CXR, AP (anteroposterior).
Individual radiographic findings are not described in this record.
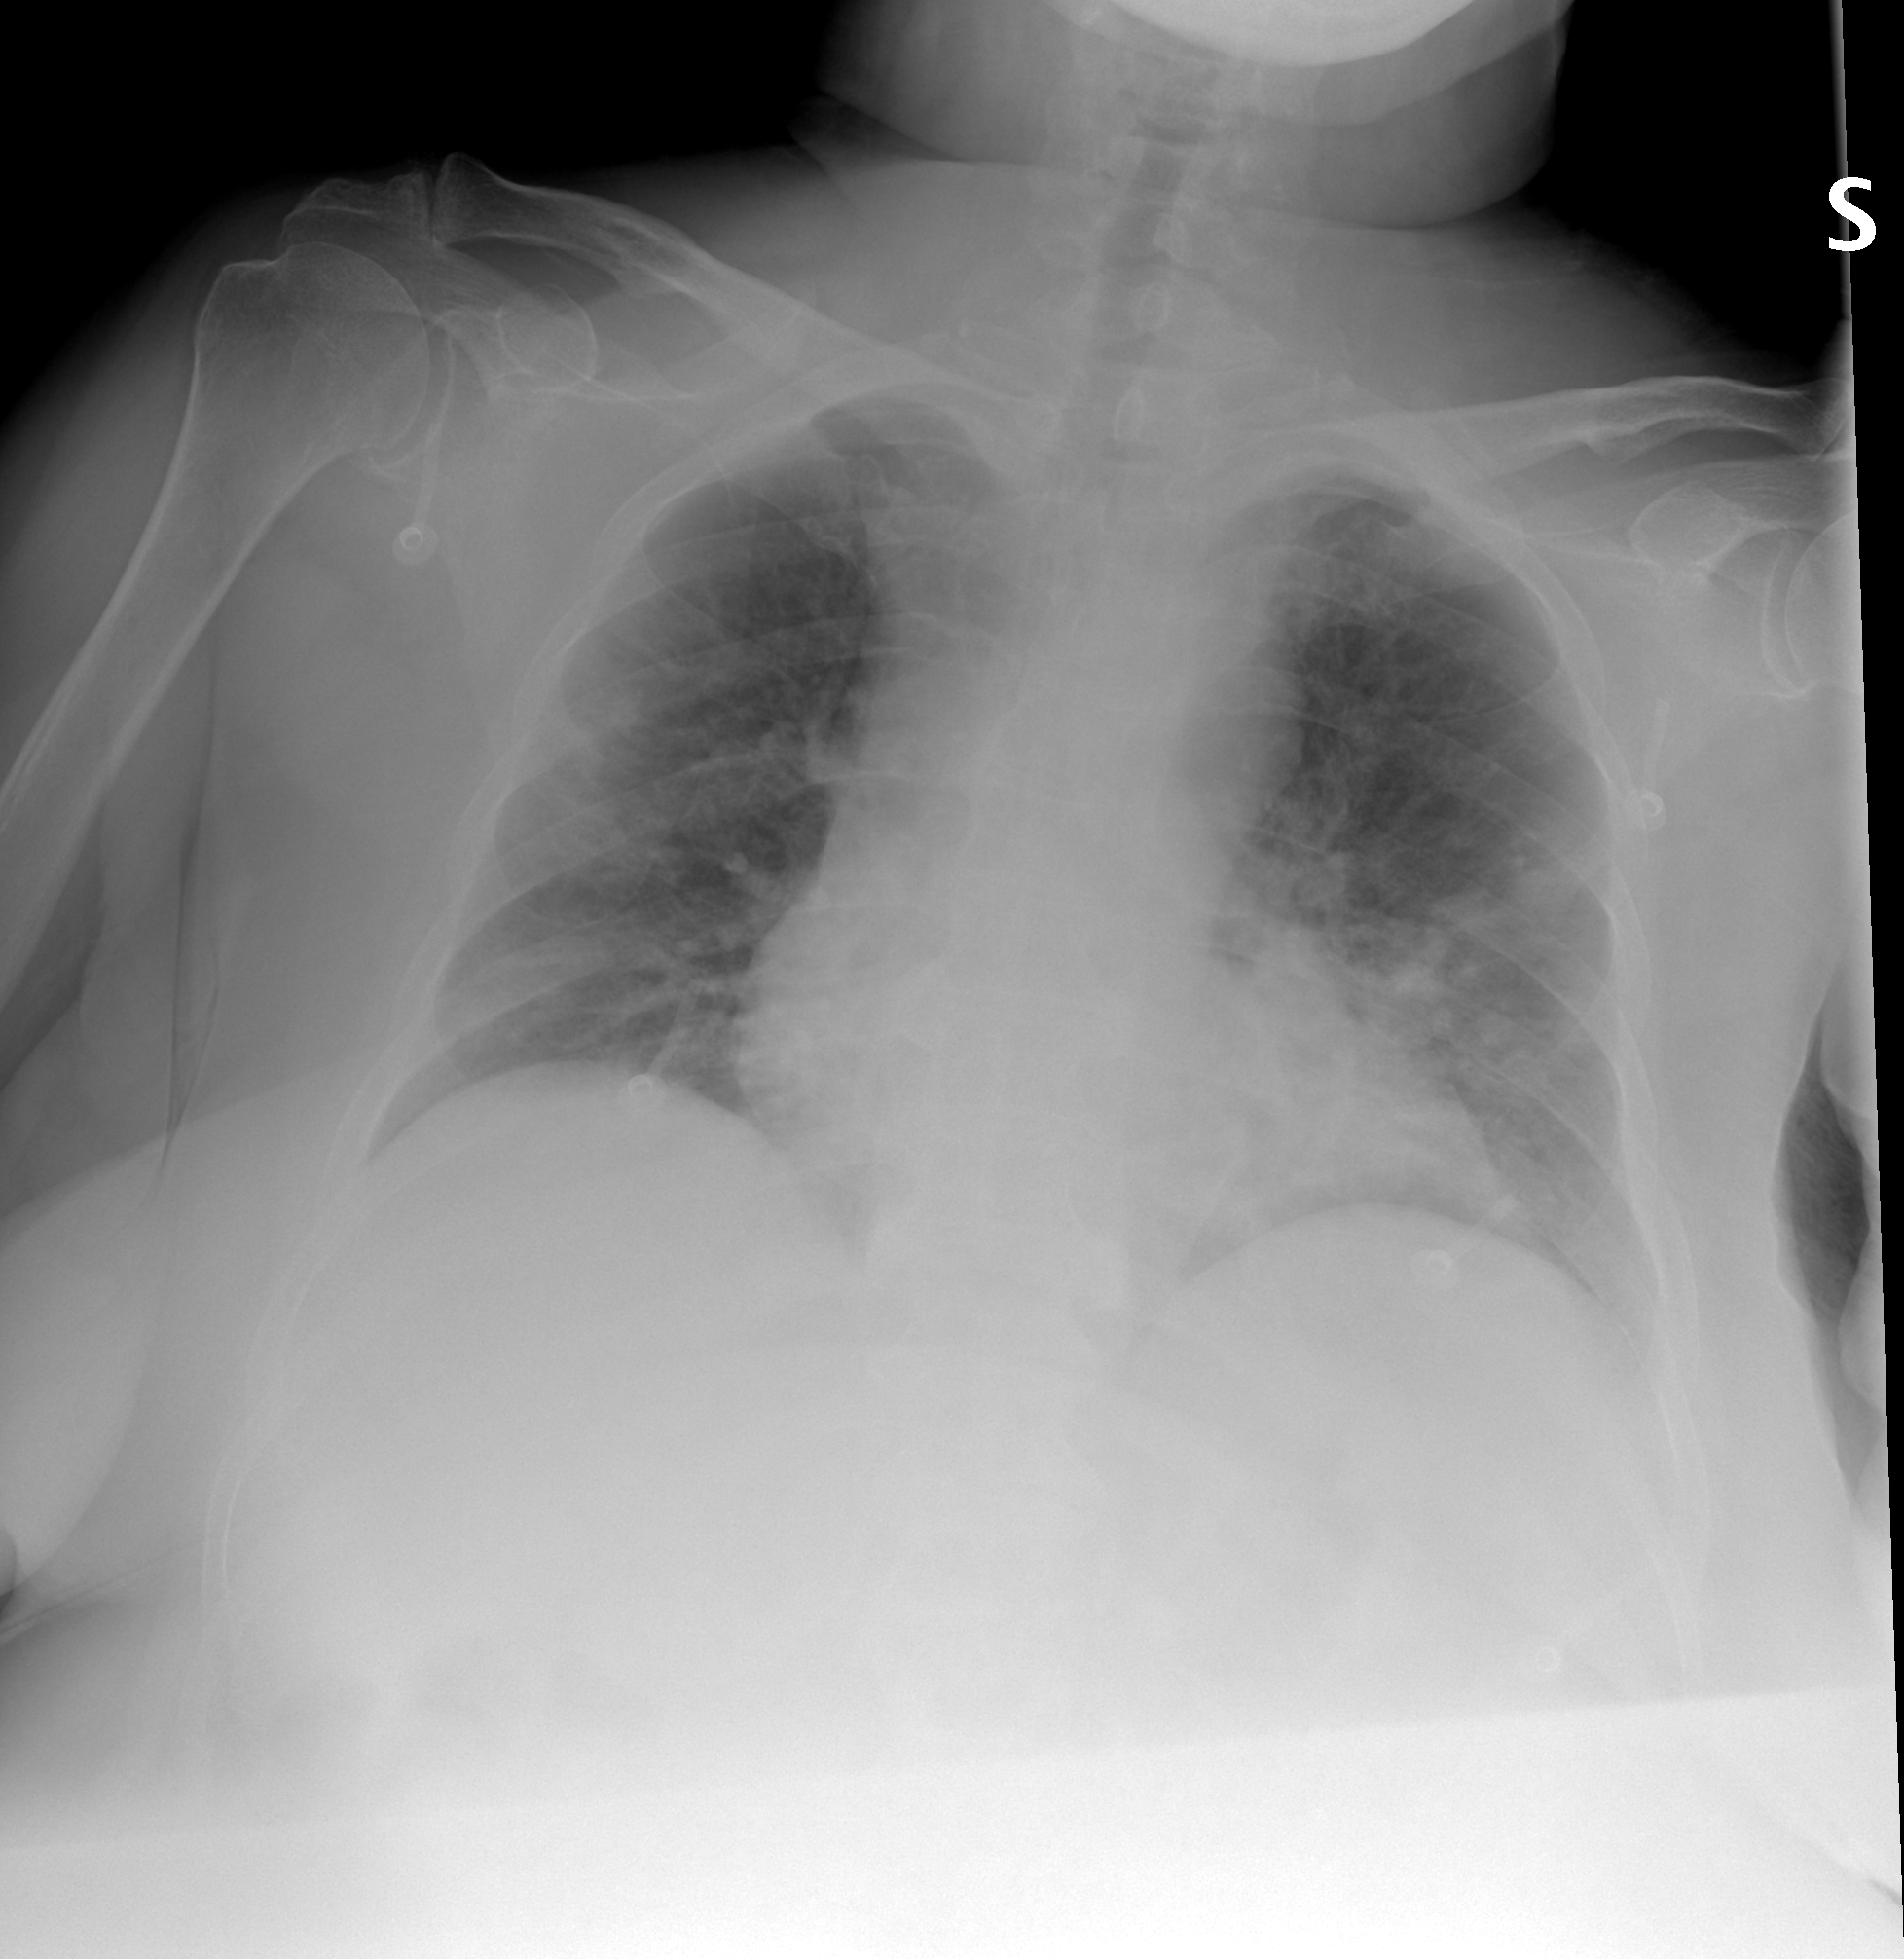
The patient tested positive for COVID-19 on a nasopharyngeal swab.